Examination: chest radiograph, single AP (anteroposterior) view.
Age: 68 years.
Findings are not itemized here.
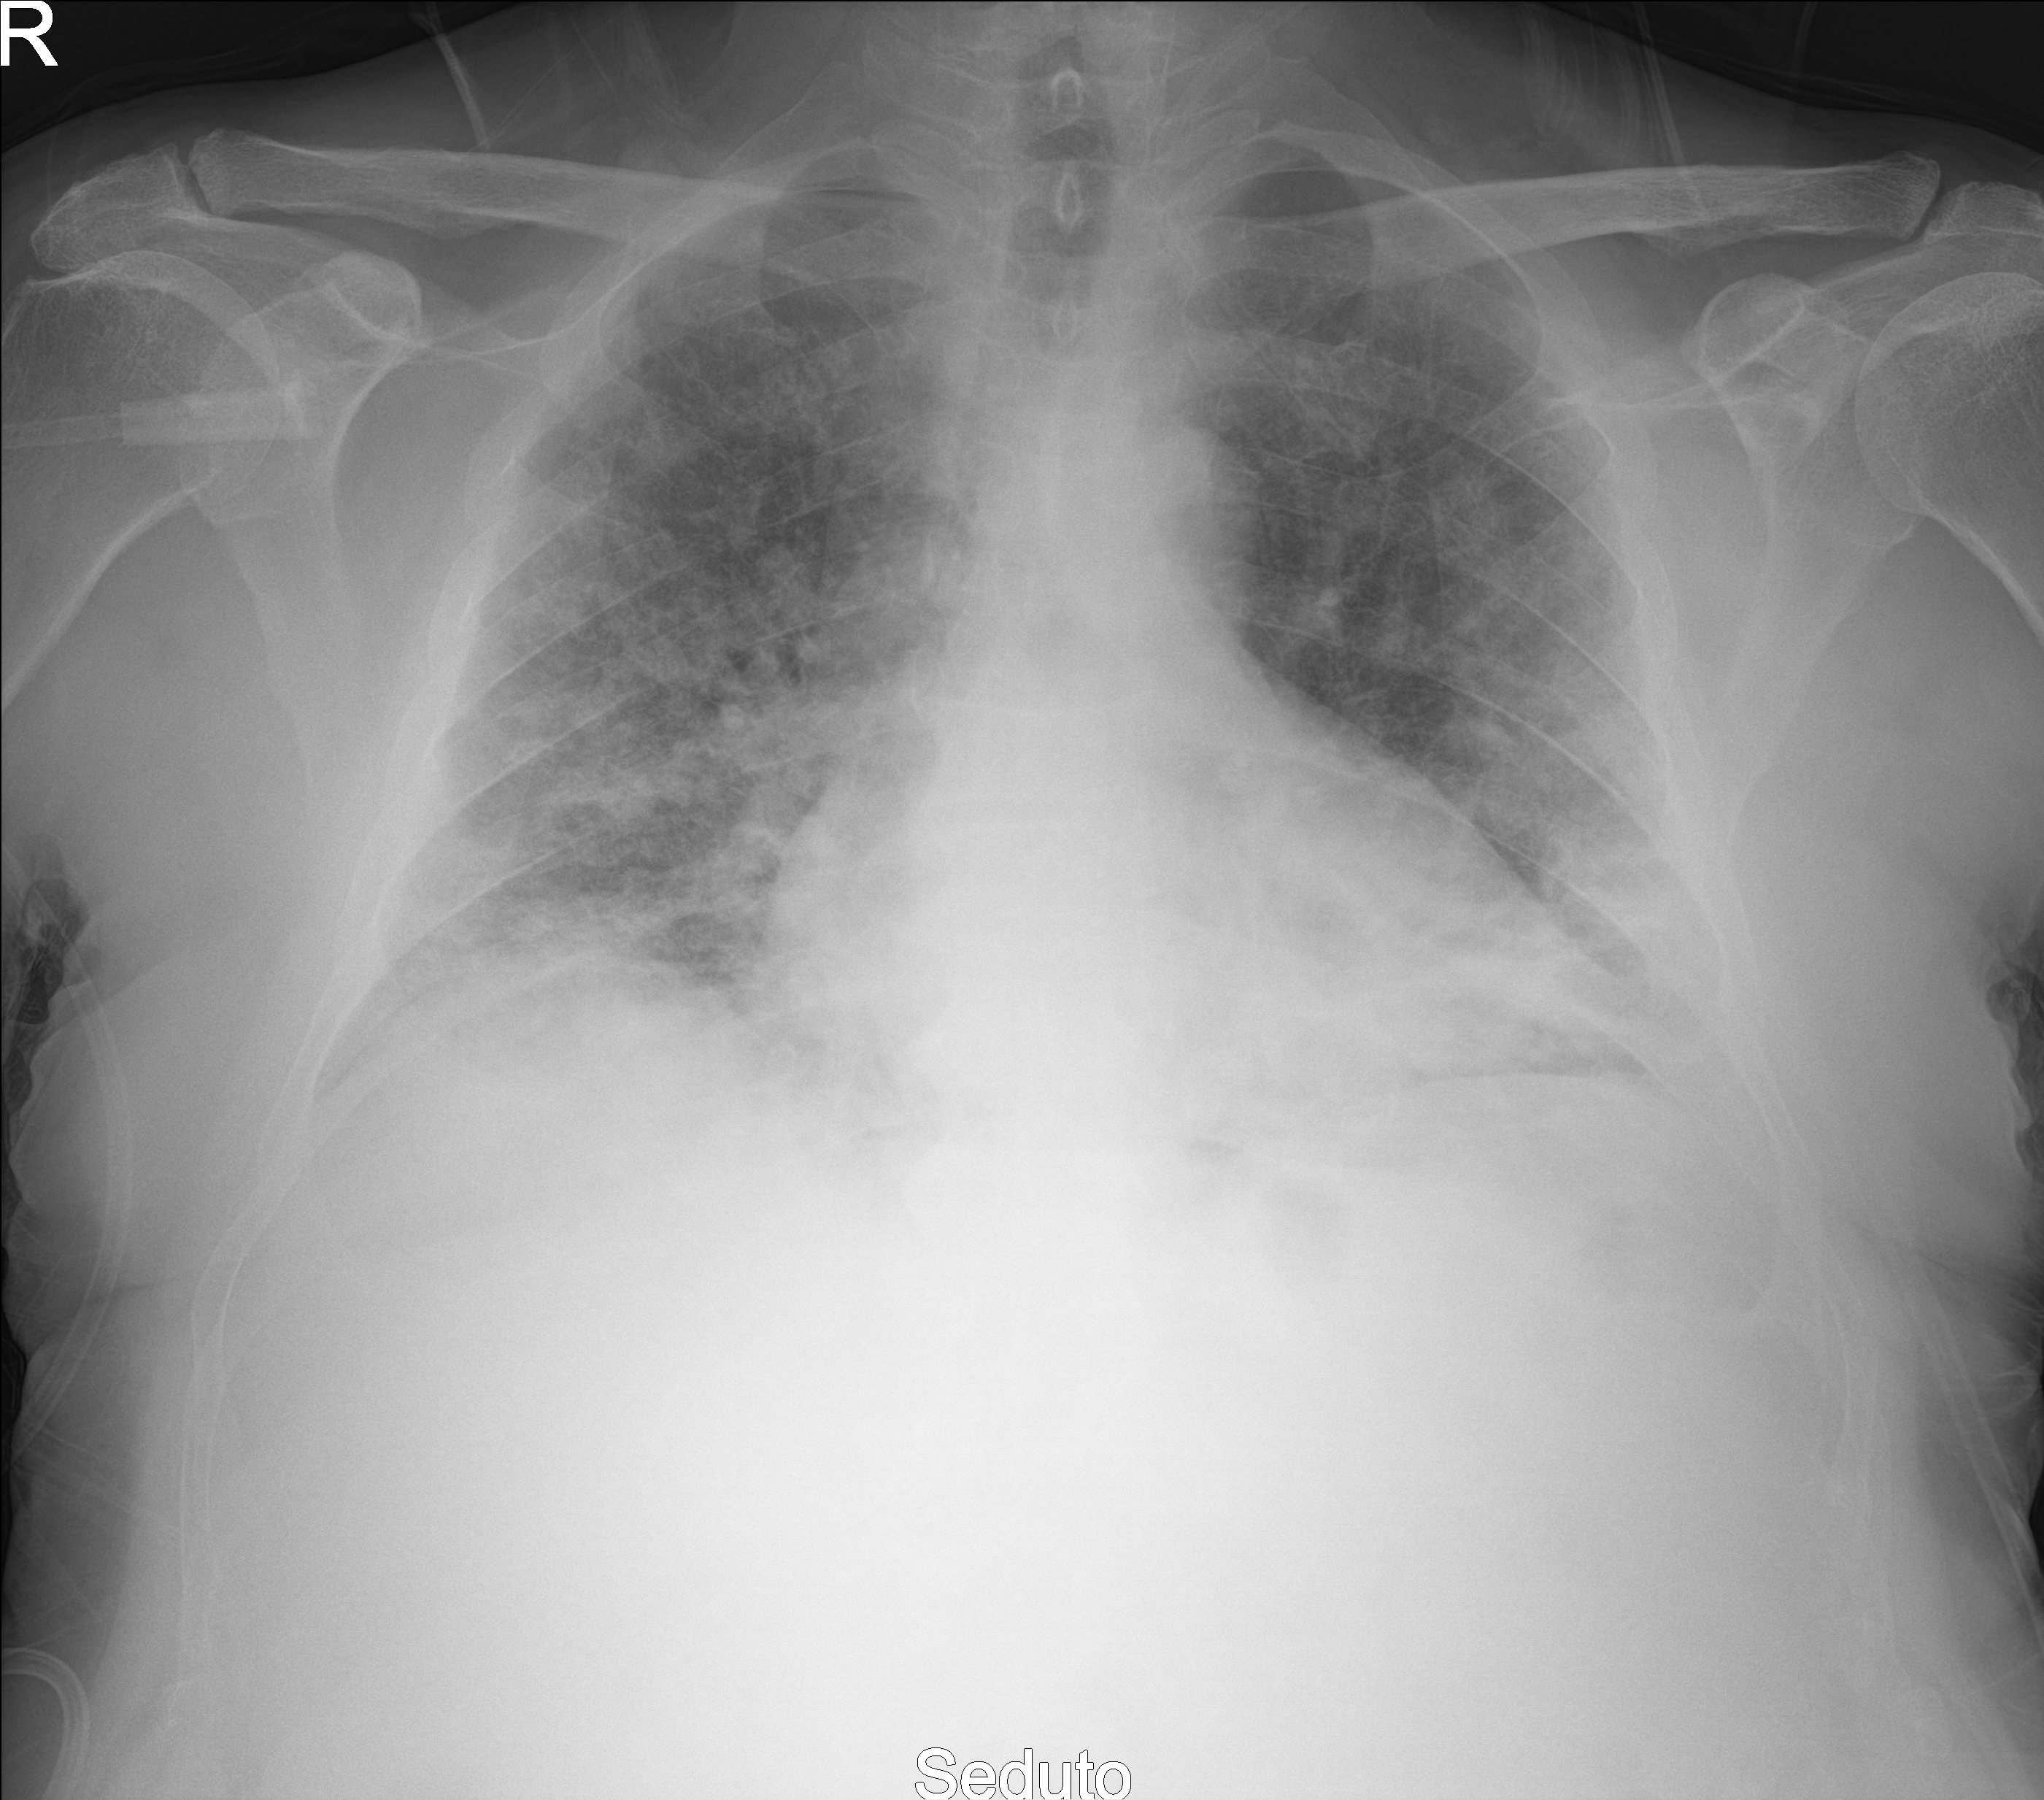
Patient sex: male
SARS-CoV-2 swab result: positive (virus detected)